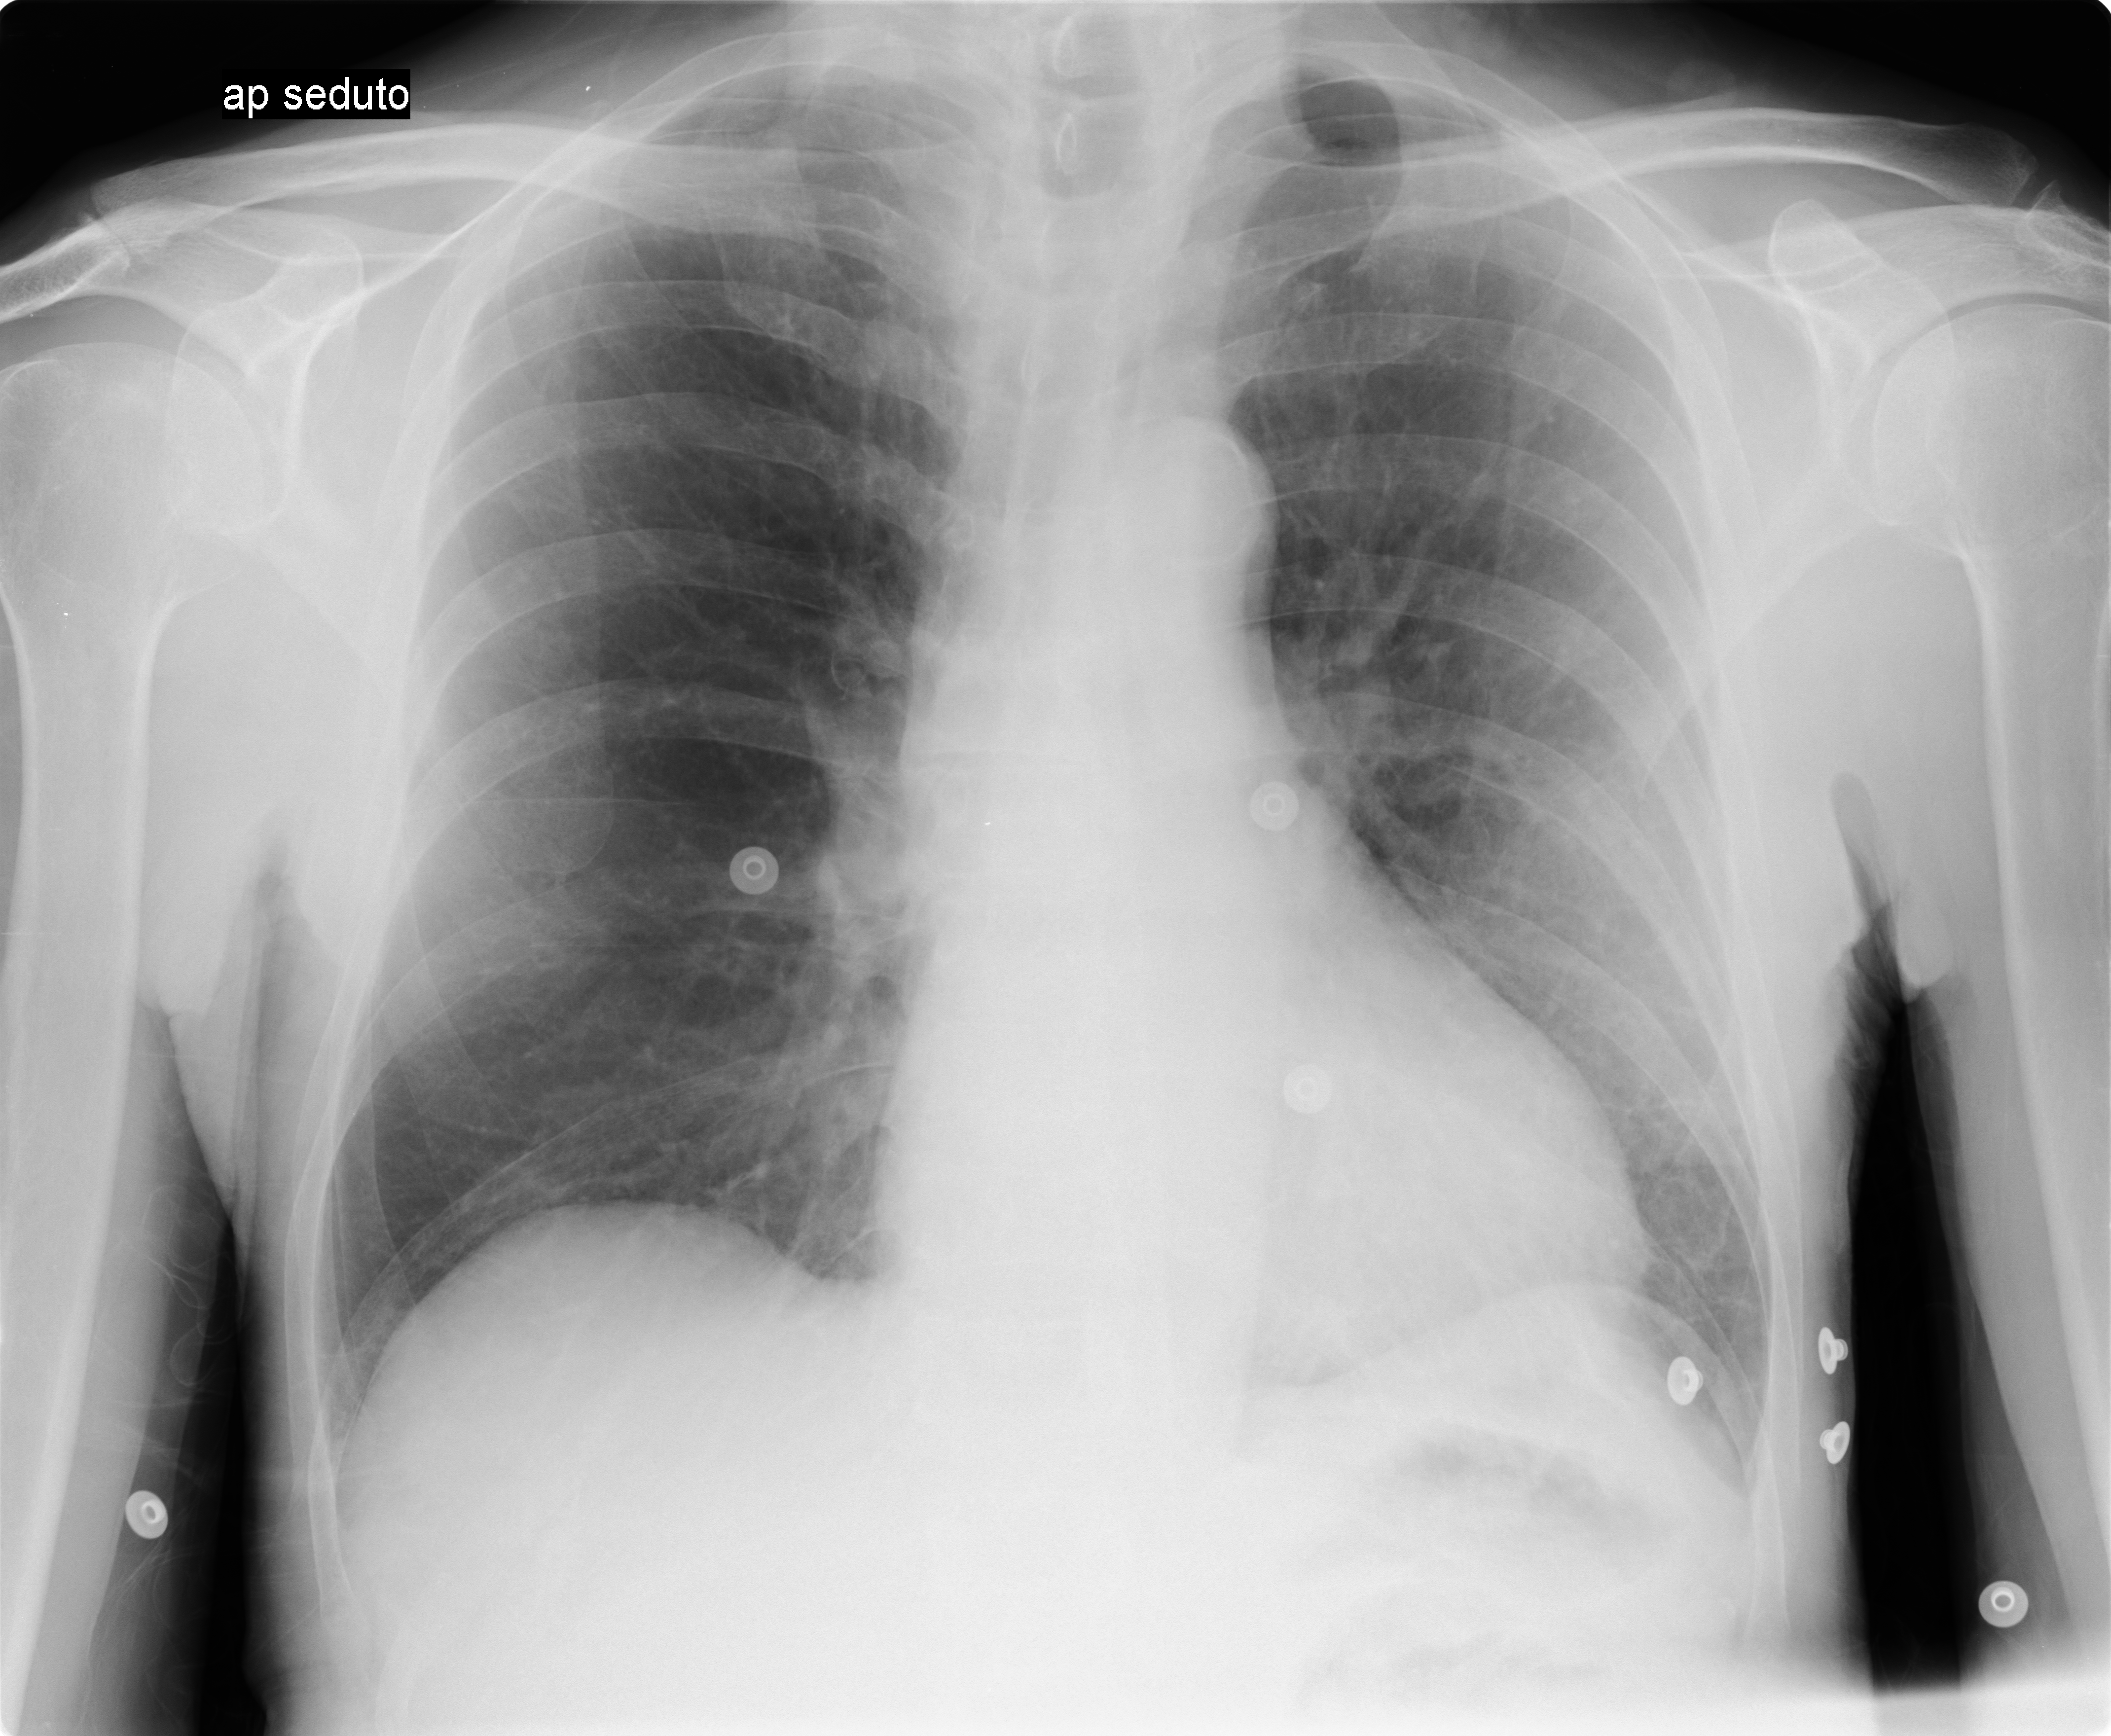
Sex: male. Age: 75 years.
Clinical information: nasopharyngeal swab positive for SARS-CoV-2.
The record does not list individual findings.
Radiograph of the thorax.
Radiologists classed the examination as showing a radiological finding.